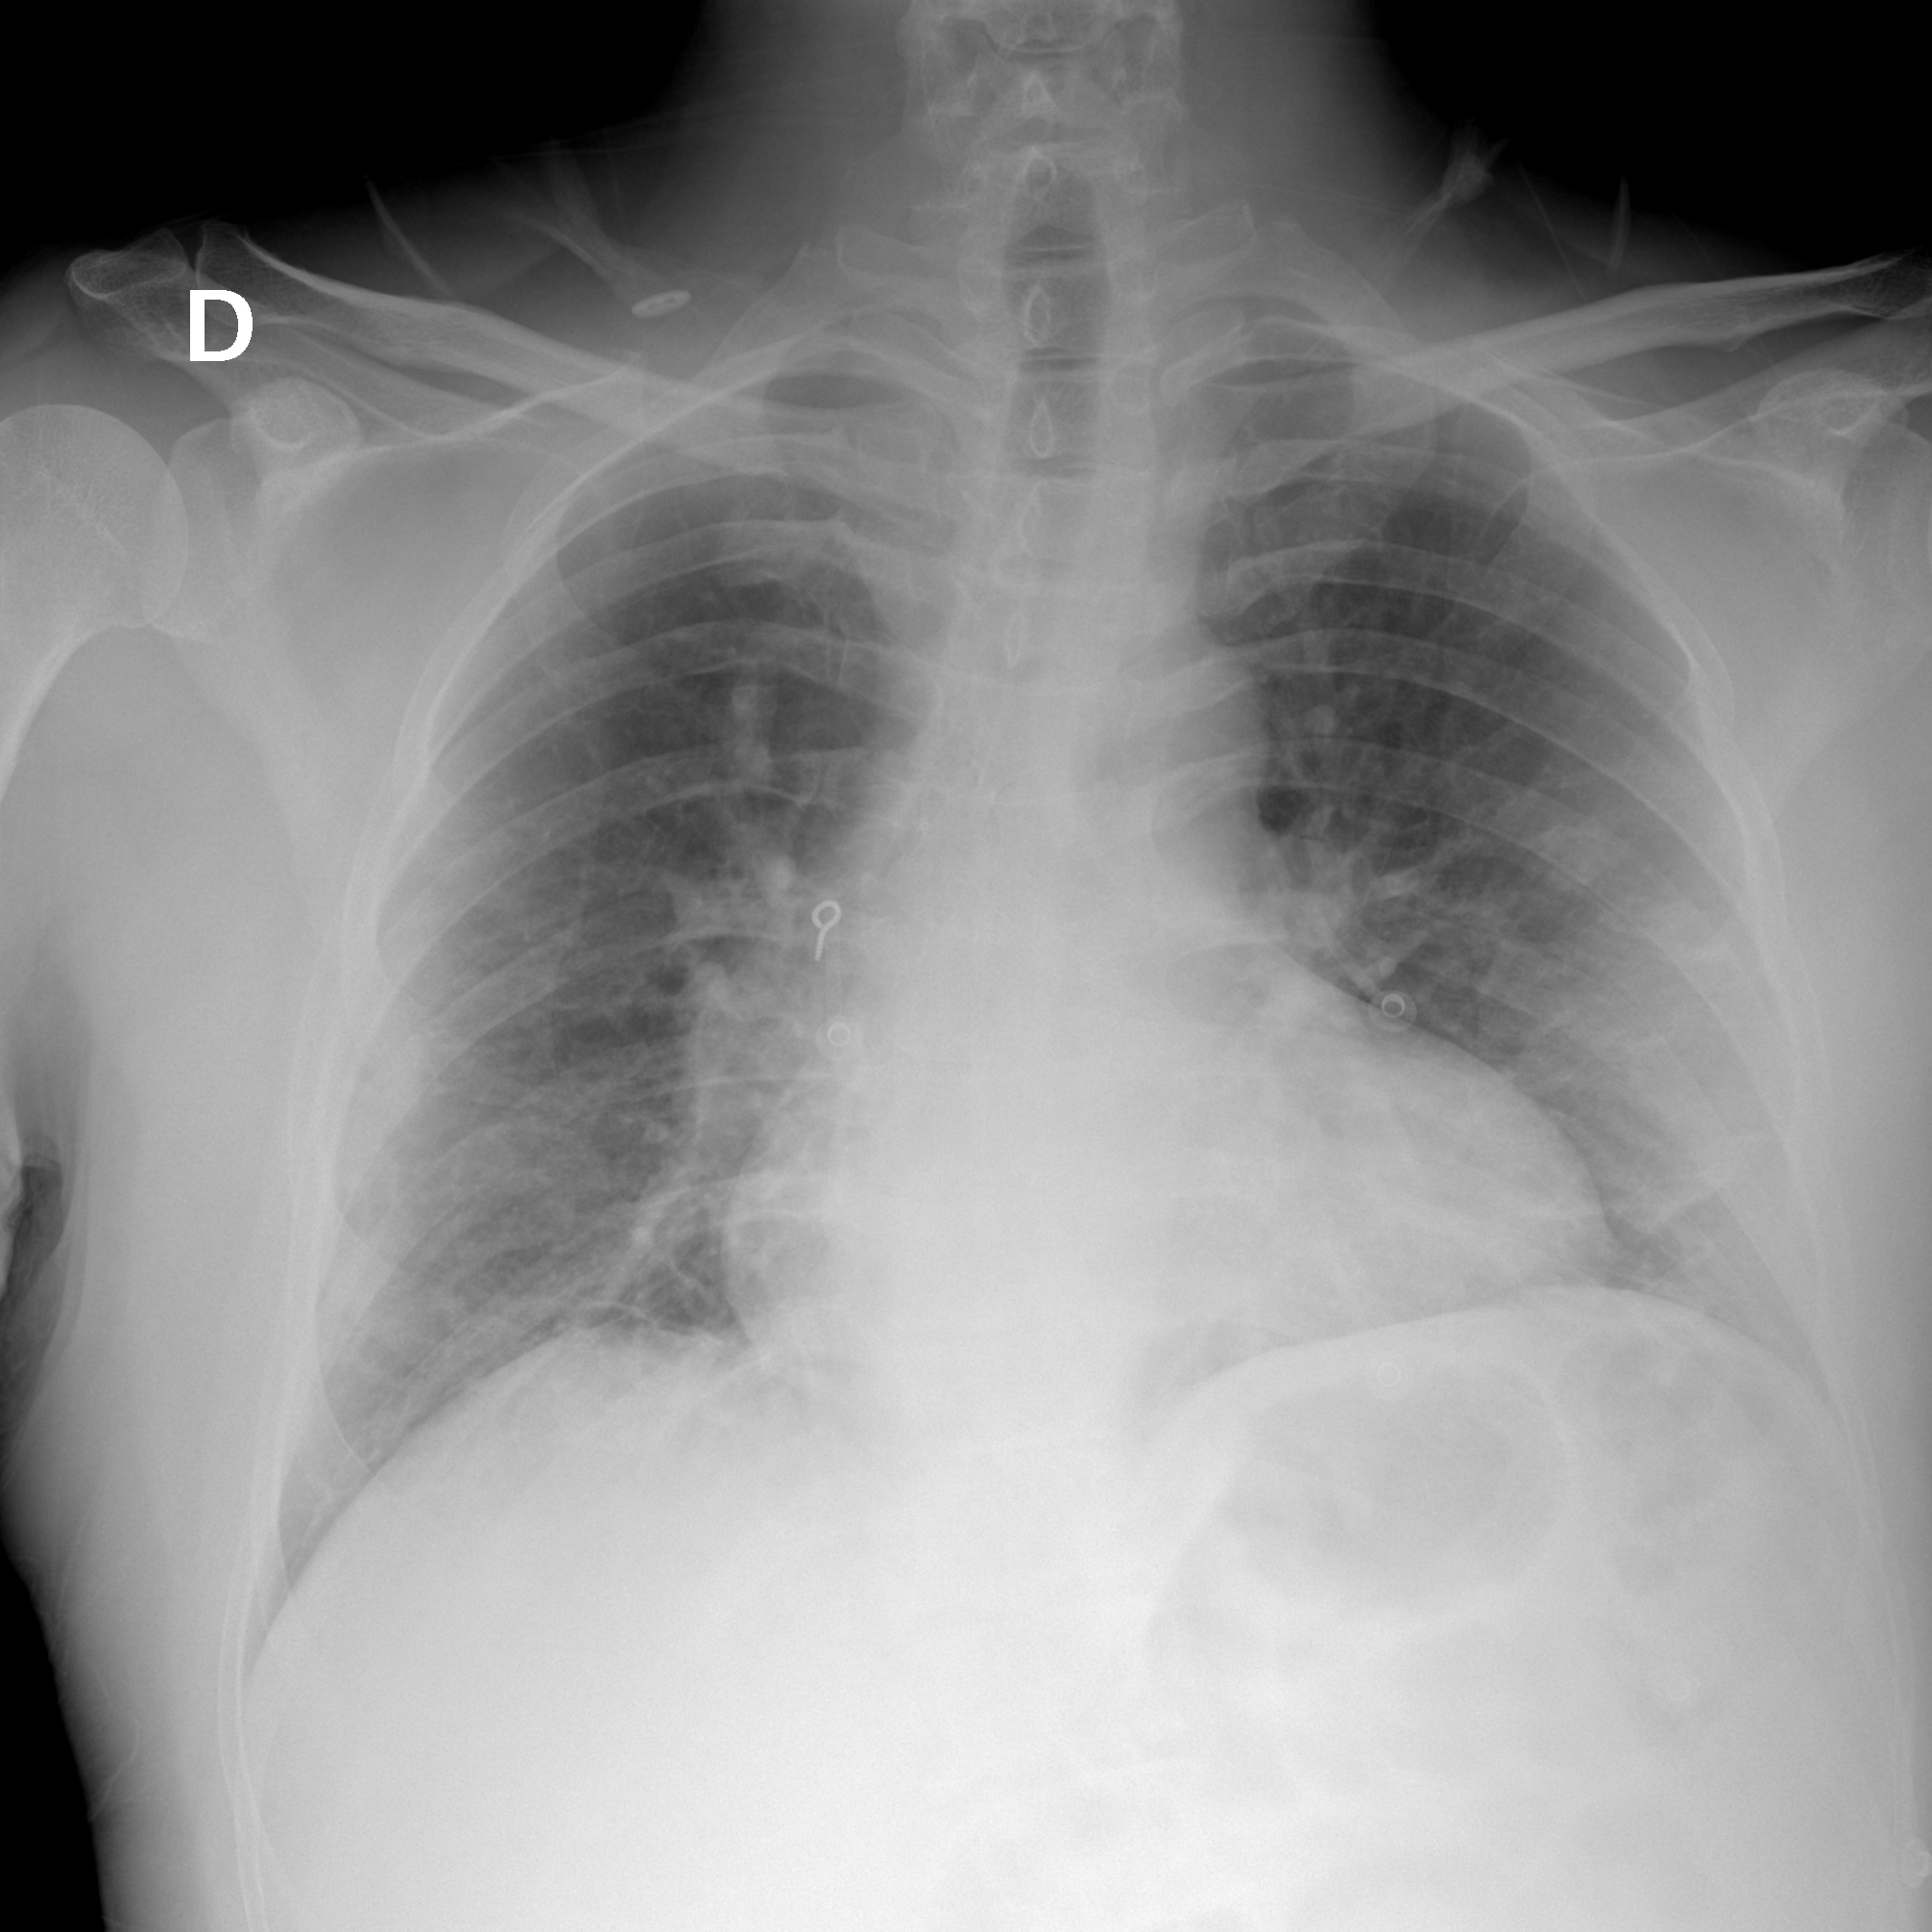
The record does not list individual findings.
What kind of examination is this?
Chest X-ray, AP (anteroposterior) projection.
The patient tested positive for COVID-19 on a nasopharyngeal swab.